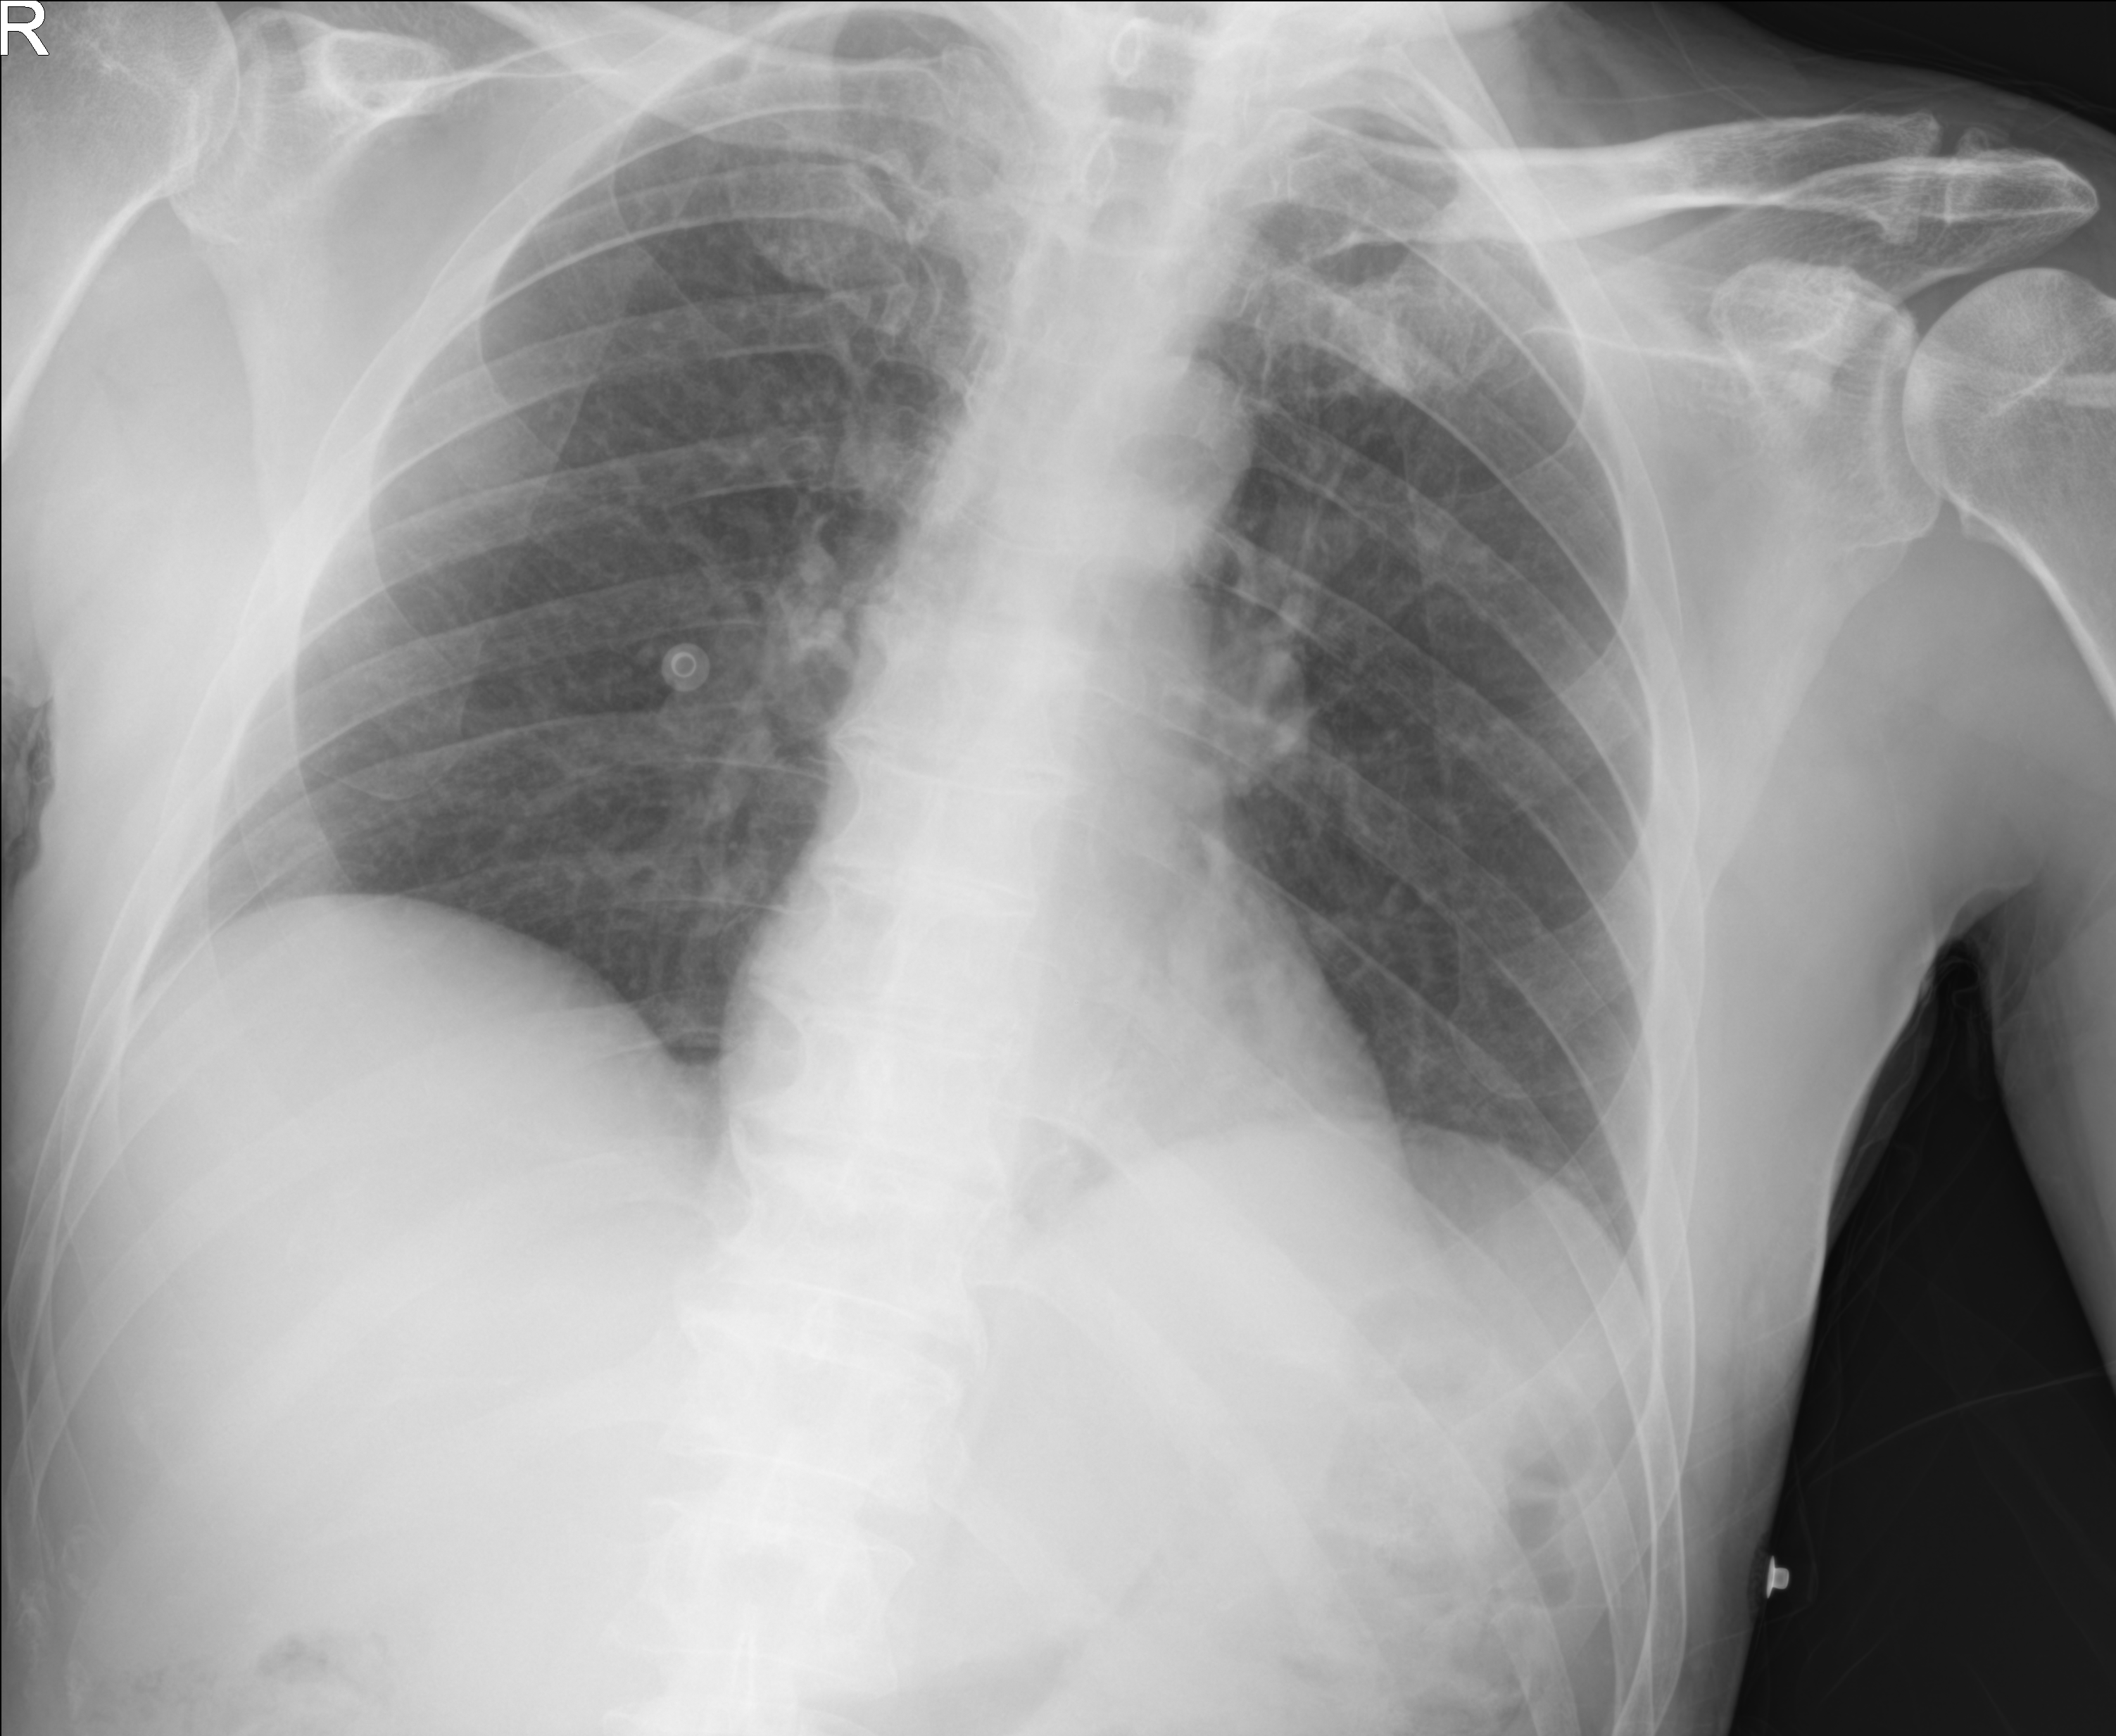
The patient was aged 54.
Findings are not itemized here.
Study: CXR
View: anteroposterior (AP)
Patient sex: male
SARS-CoV-2 swab result: negative